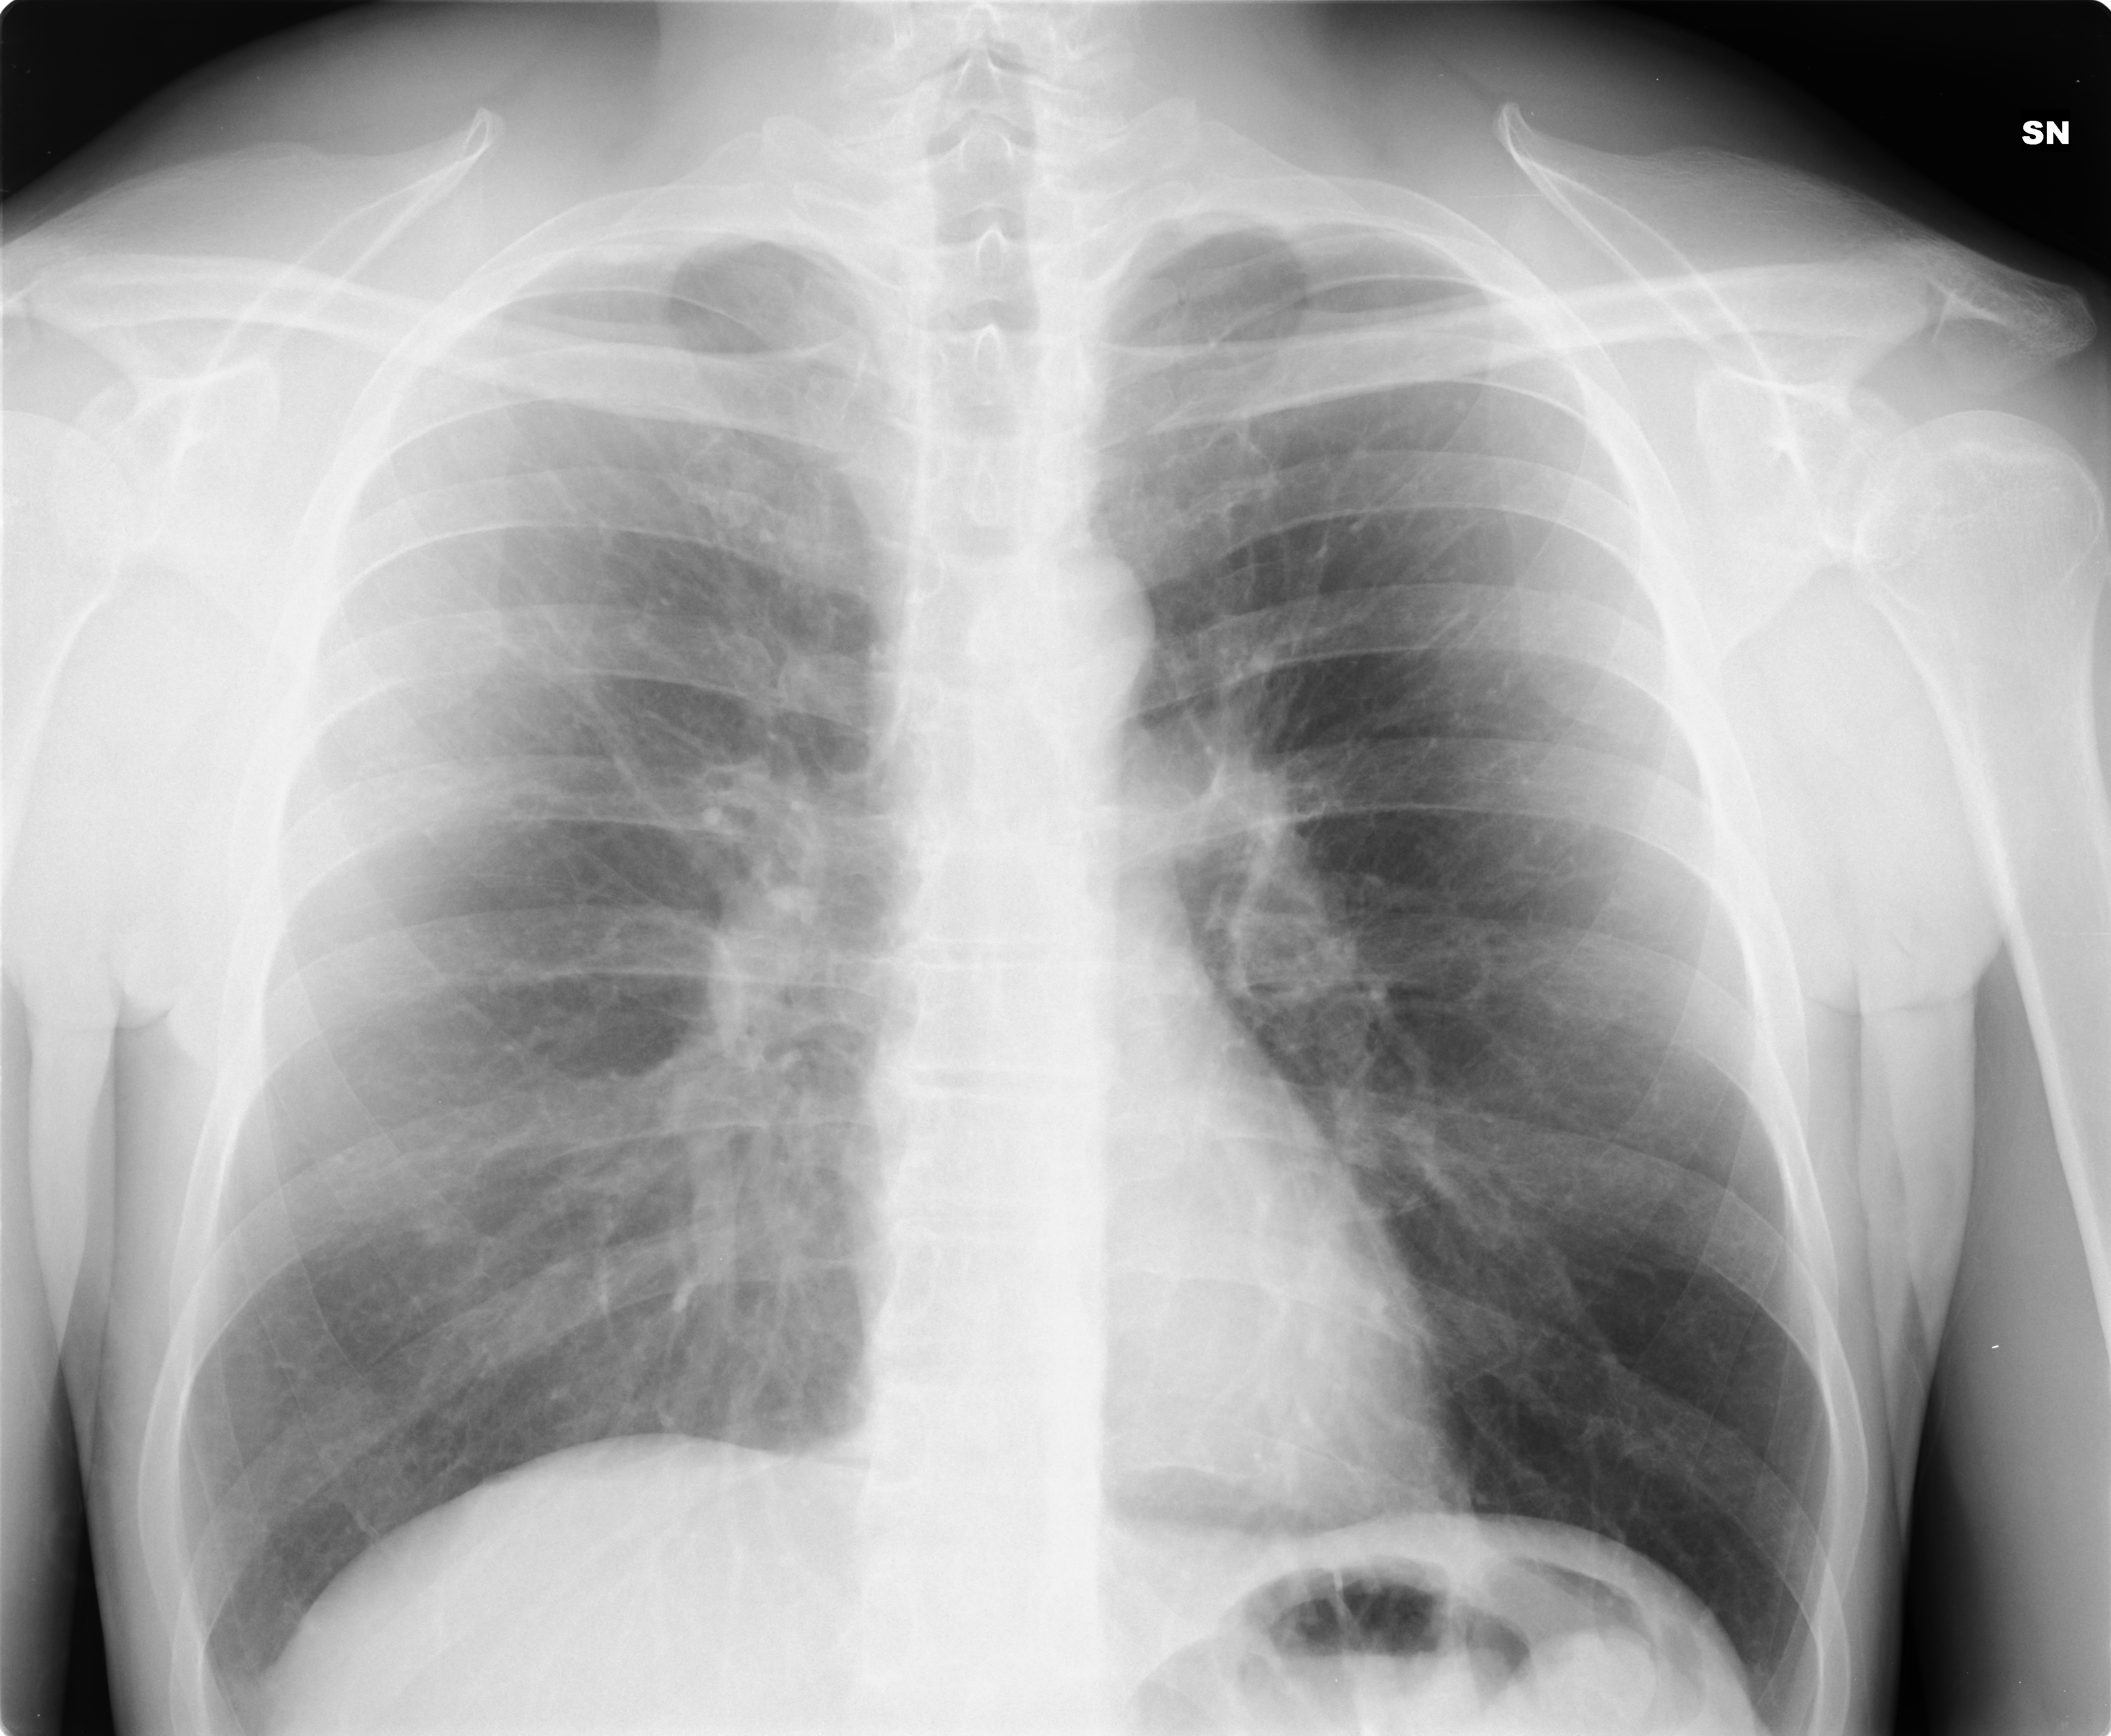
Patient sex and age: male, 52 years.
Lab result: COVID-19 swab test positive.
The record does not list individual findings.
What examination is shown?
Radiograph of the thorax.
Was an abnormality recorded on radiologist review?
No. Review by radiologists found no apparent lung pathology.